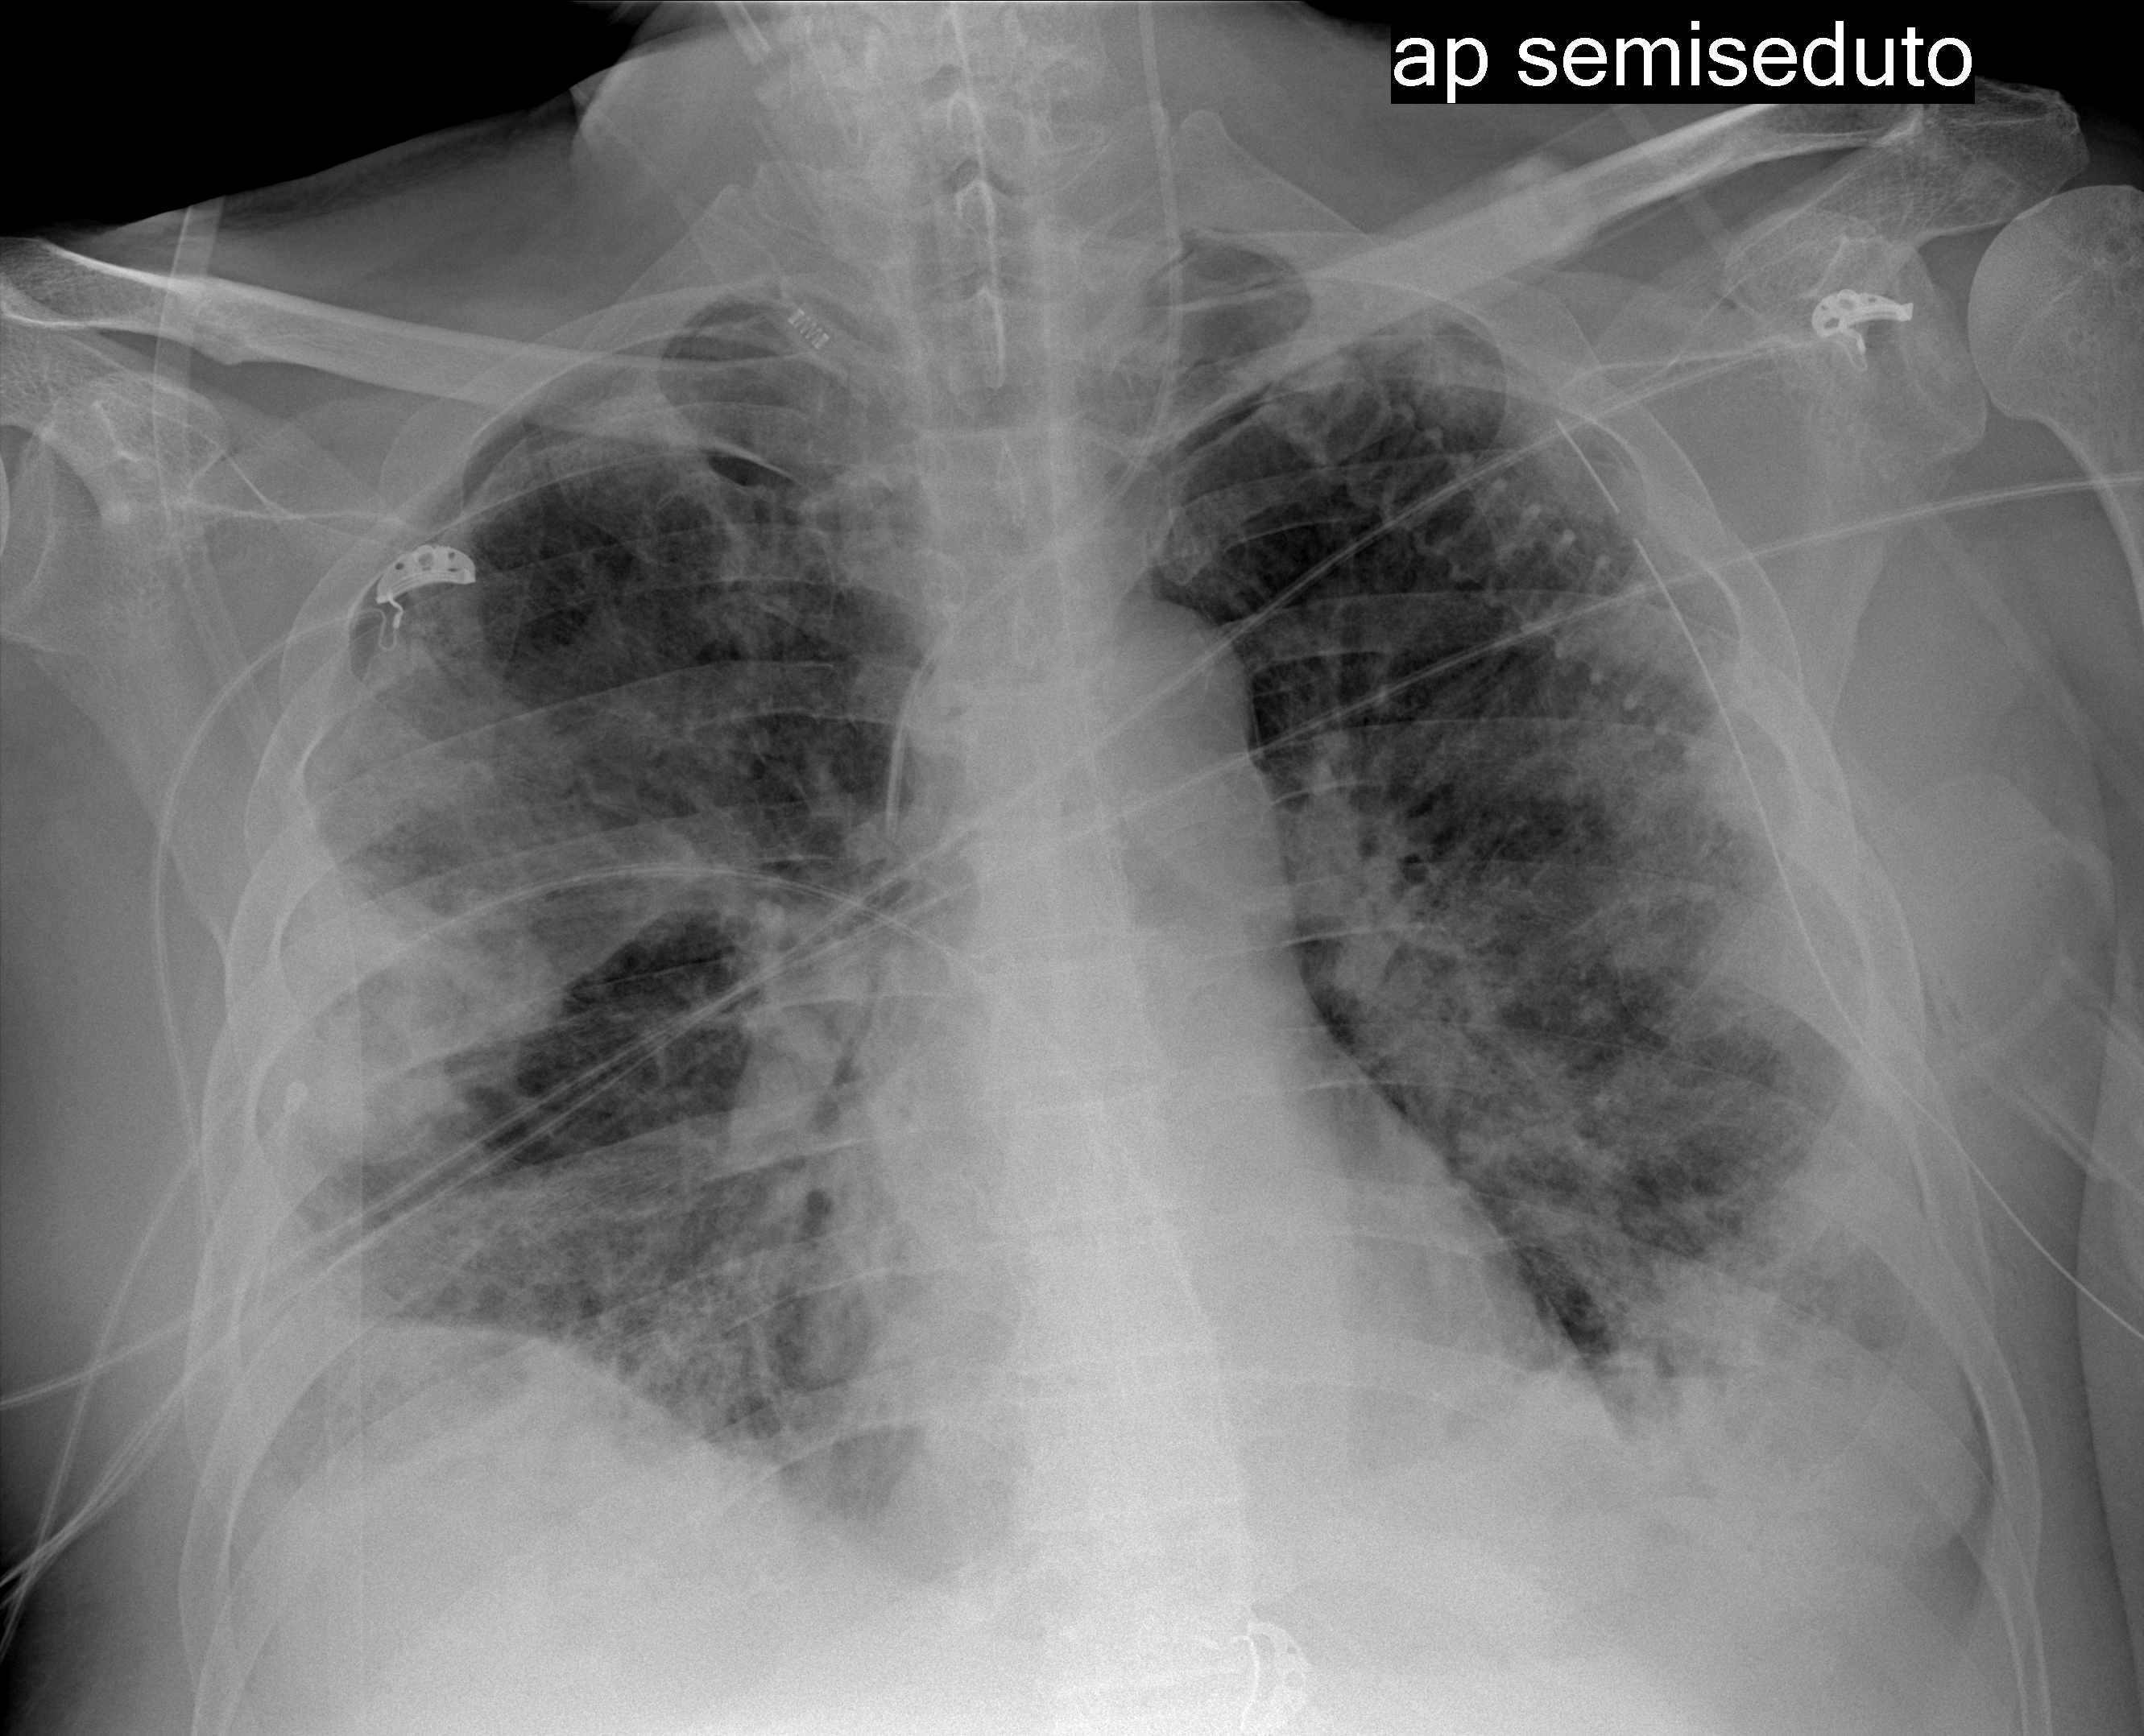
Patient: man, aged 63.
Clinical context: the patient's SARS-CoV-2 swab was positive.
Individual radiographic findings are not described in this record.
This is a chest radiograph in the anteroposterior (AP) projection.
Radiologists classed the examination as showing a radiological finding.